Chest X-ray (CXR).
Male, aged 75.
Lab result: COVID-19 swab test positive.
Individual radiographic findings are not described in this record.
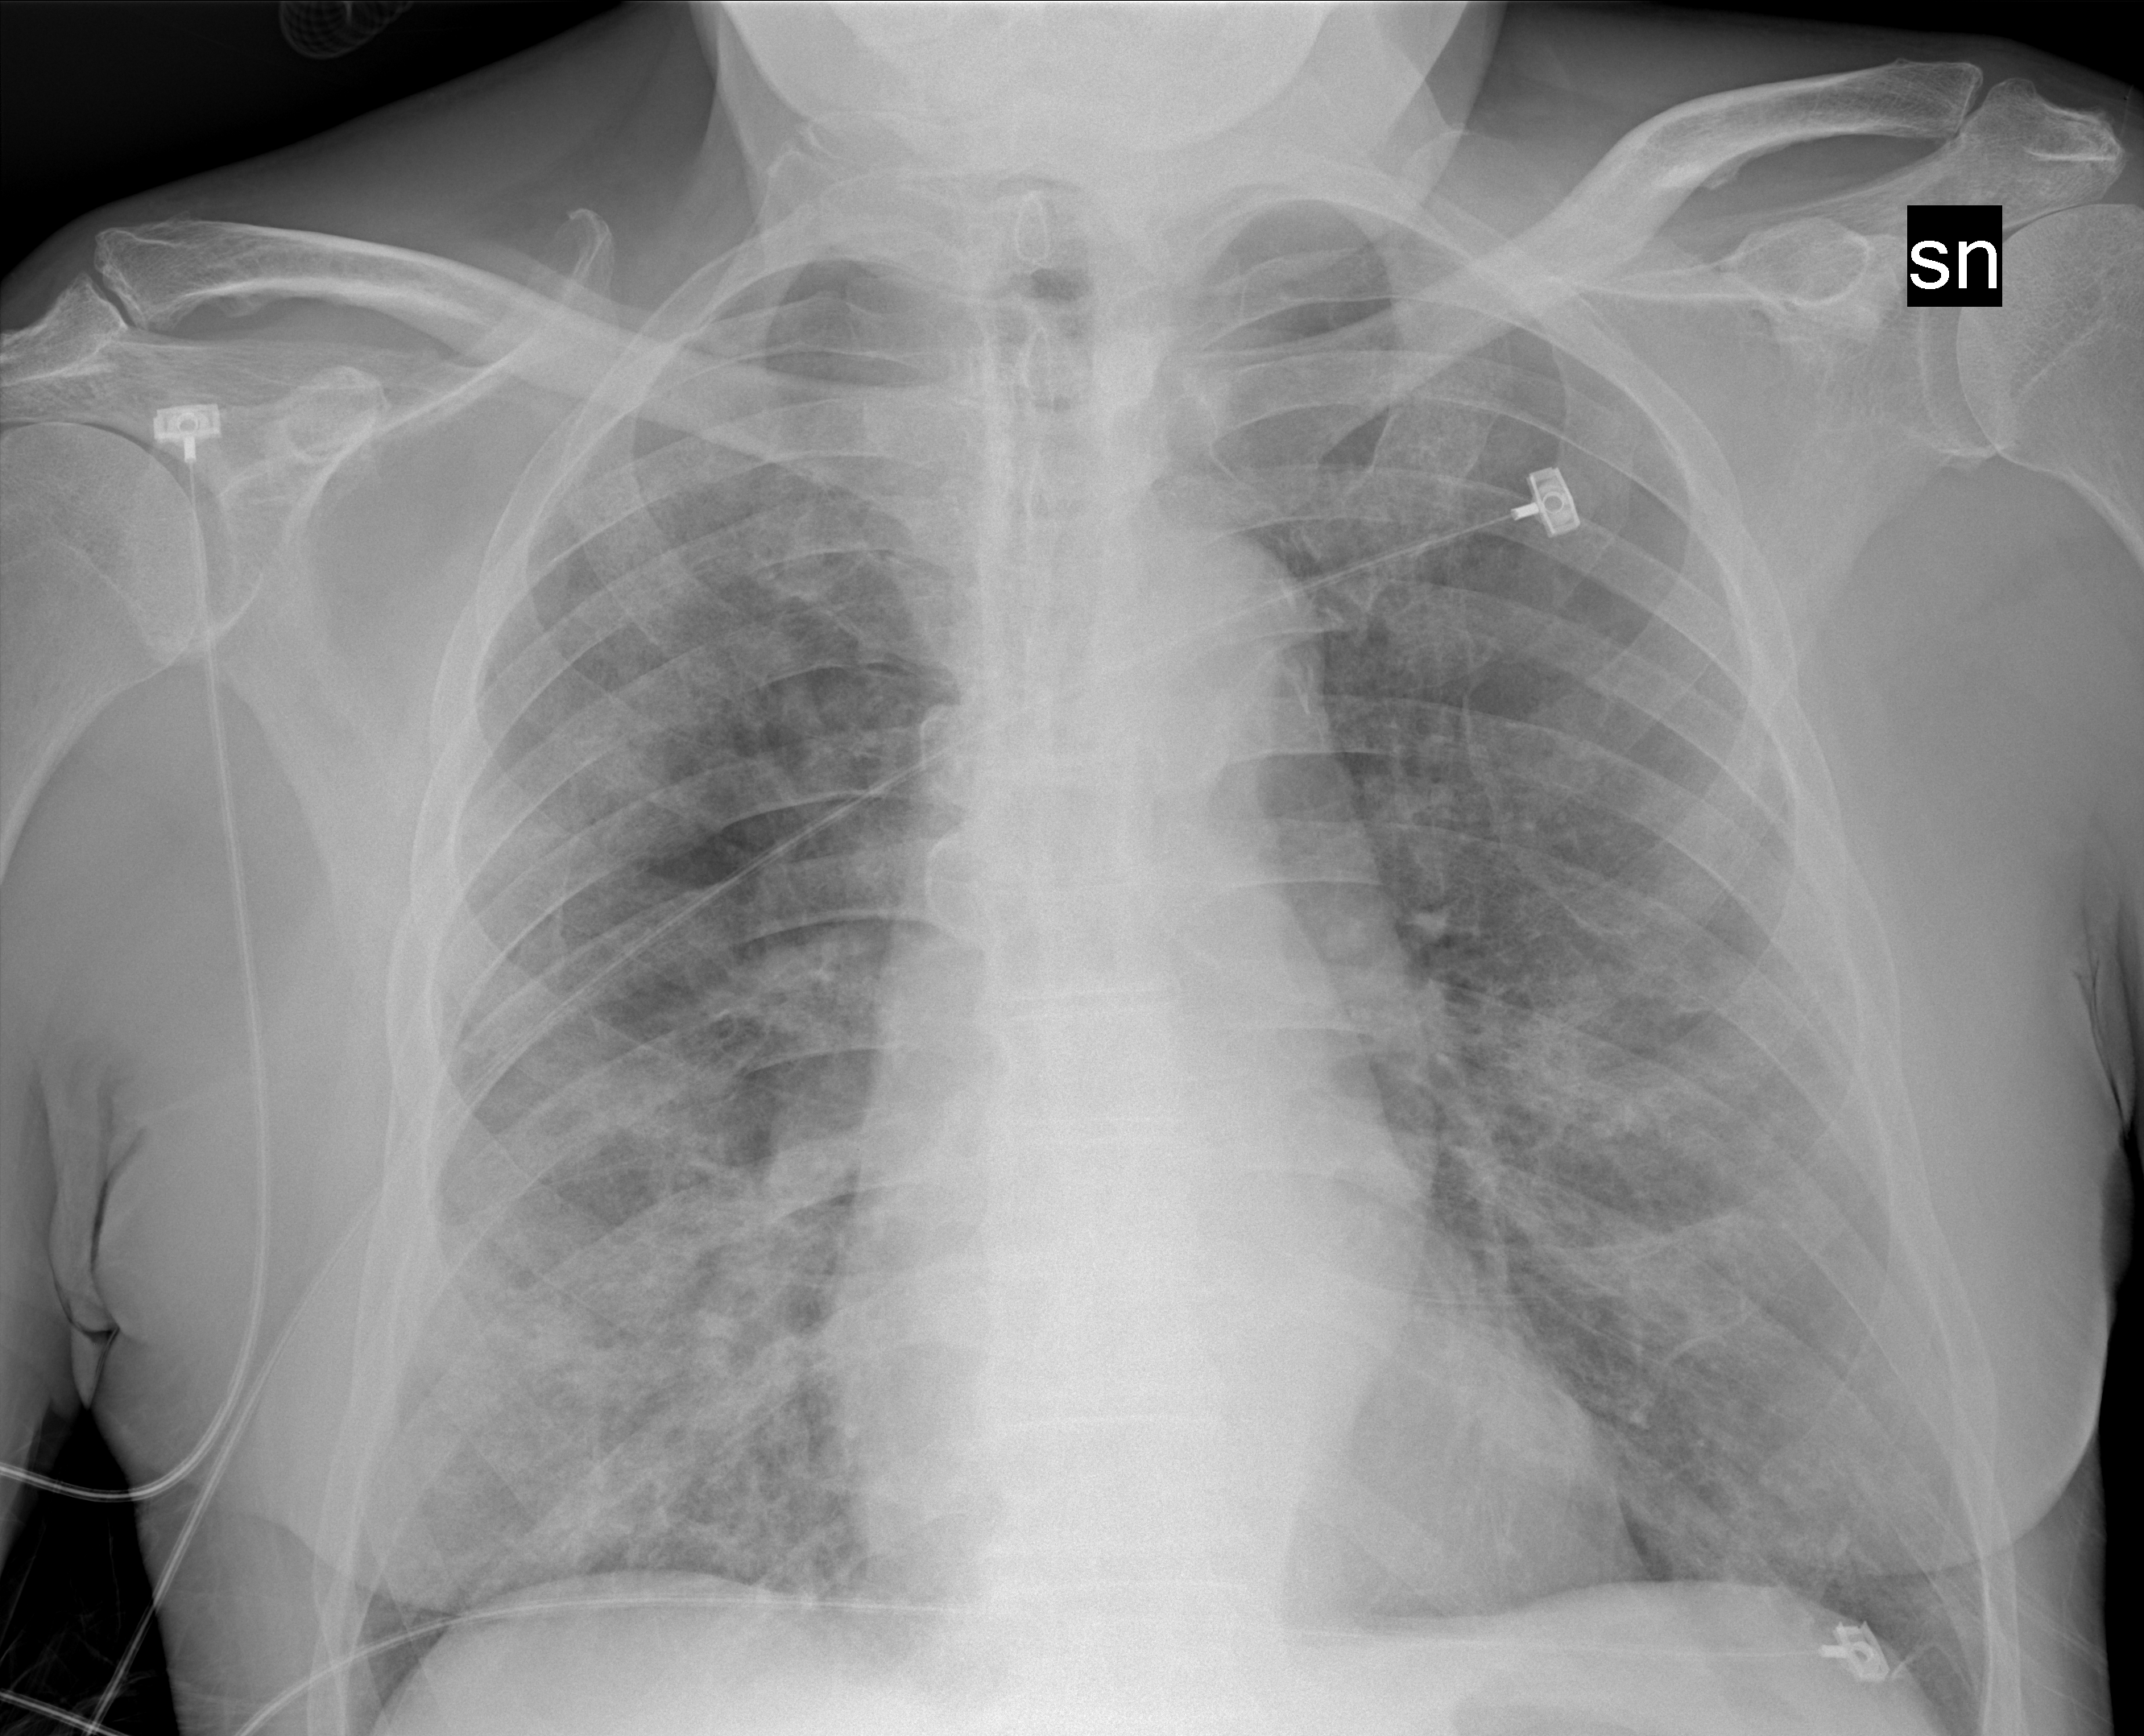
Radiologists recorded an abnormal finding.